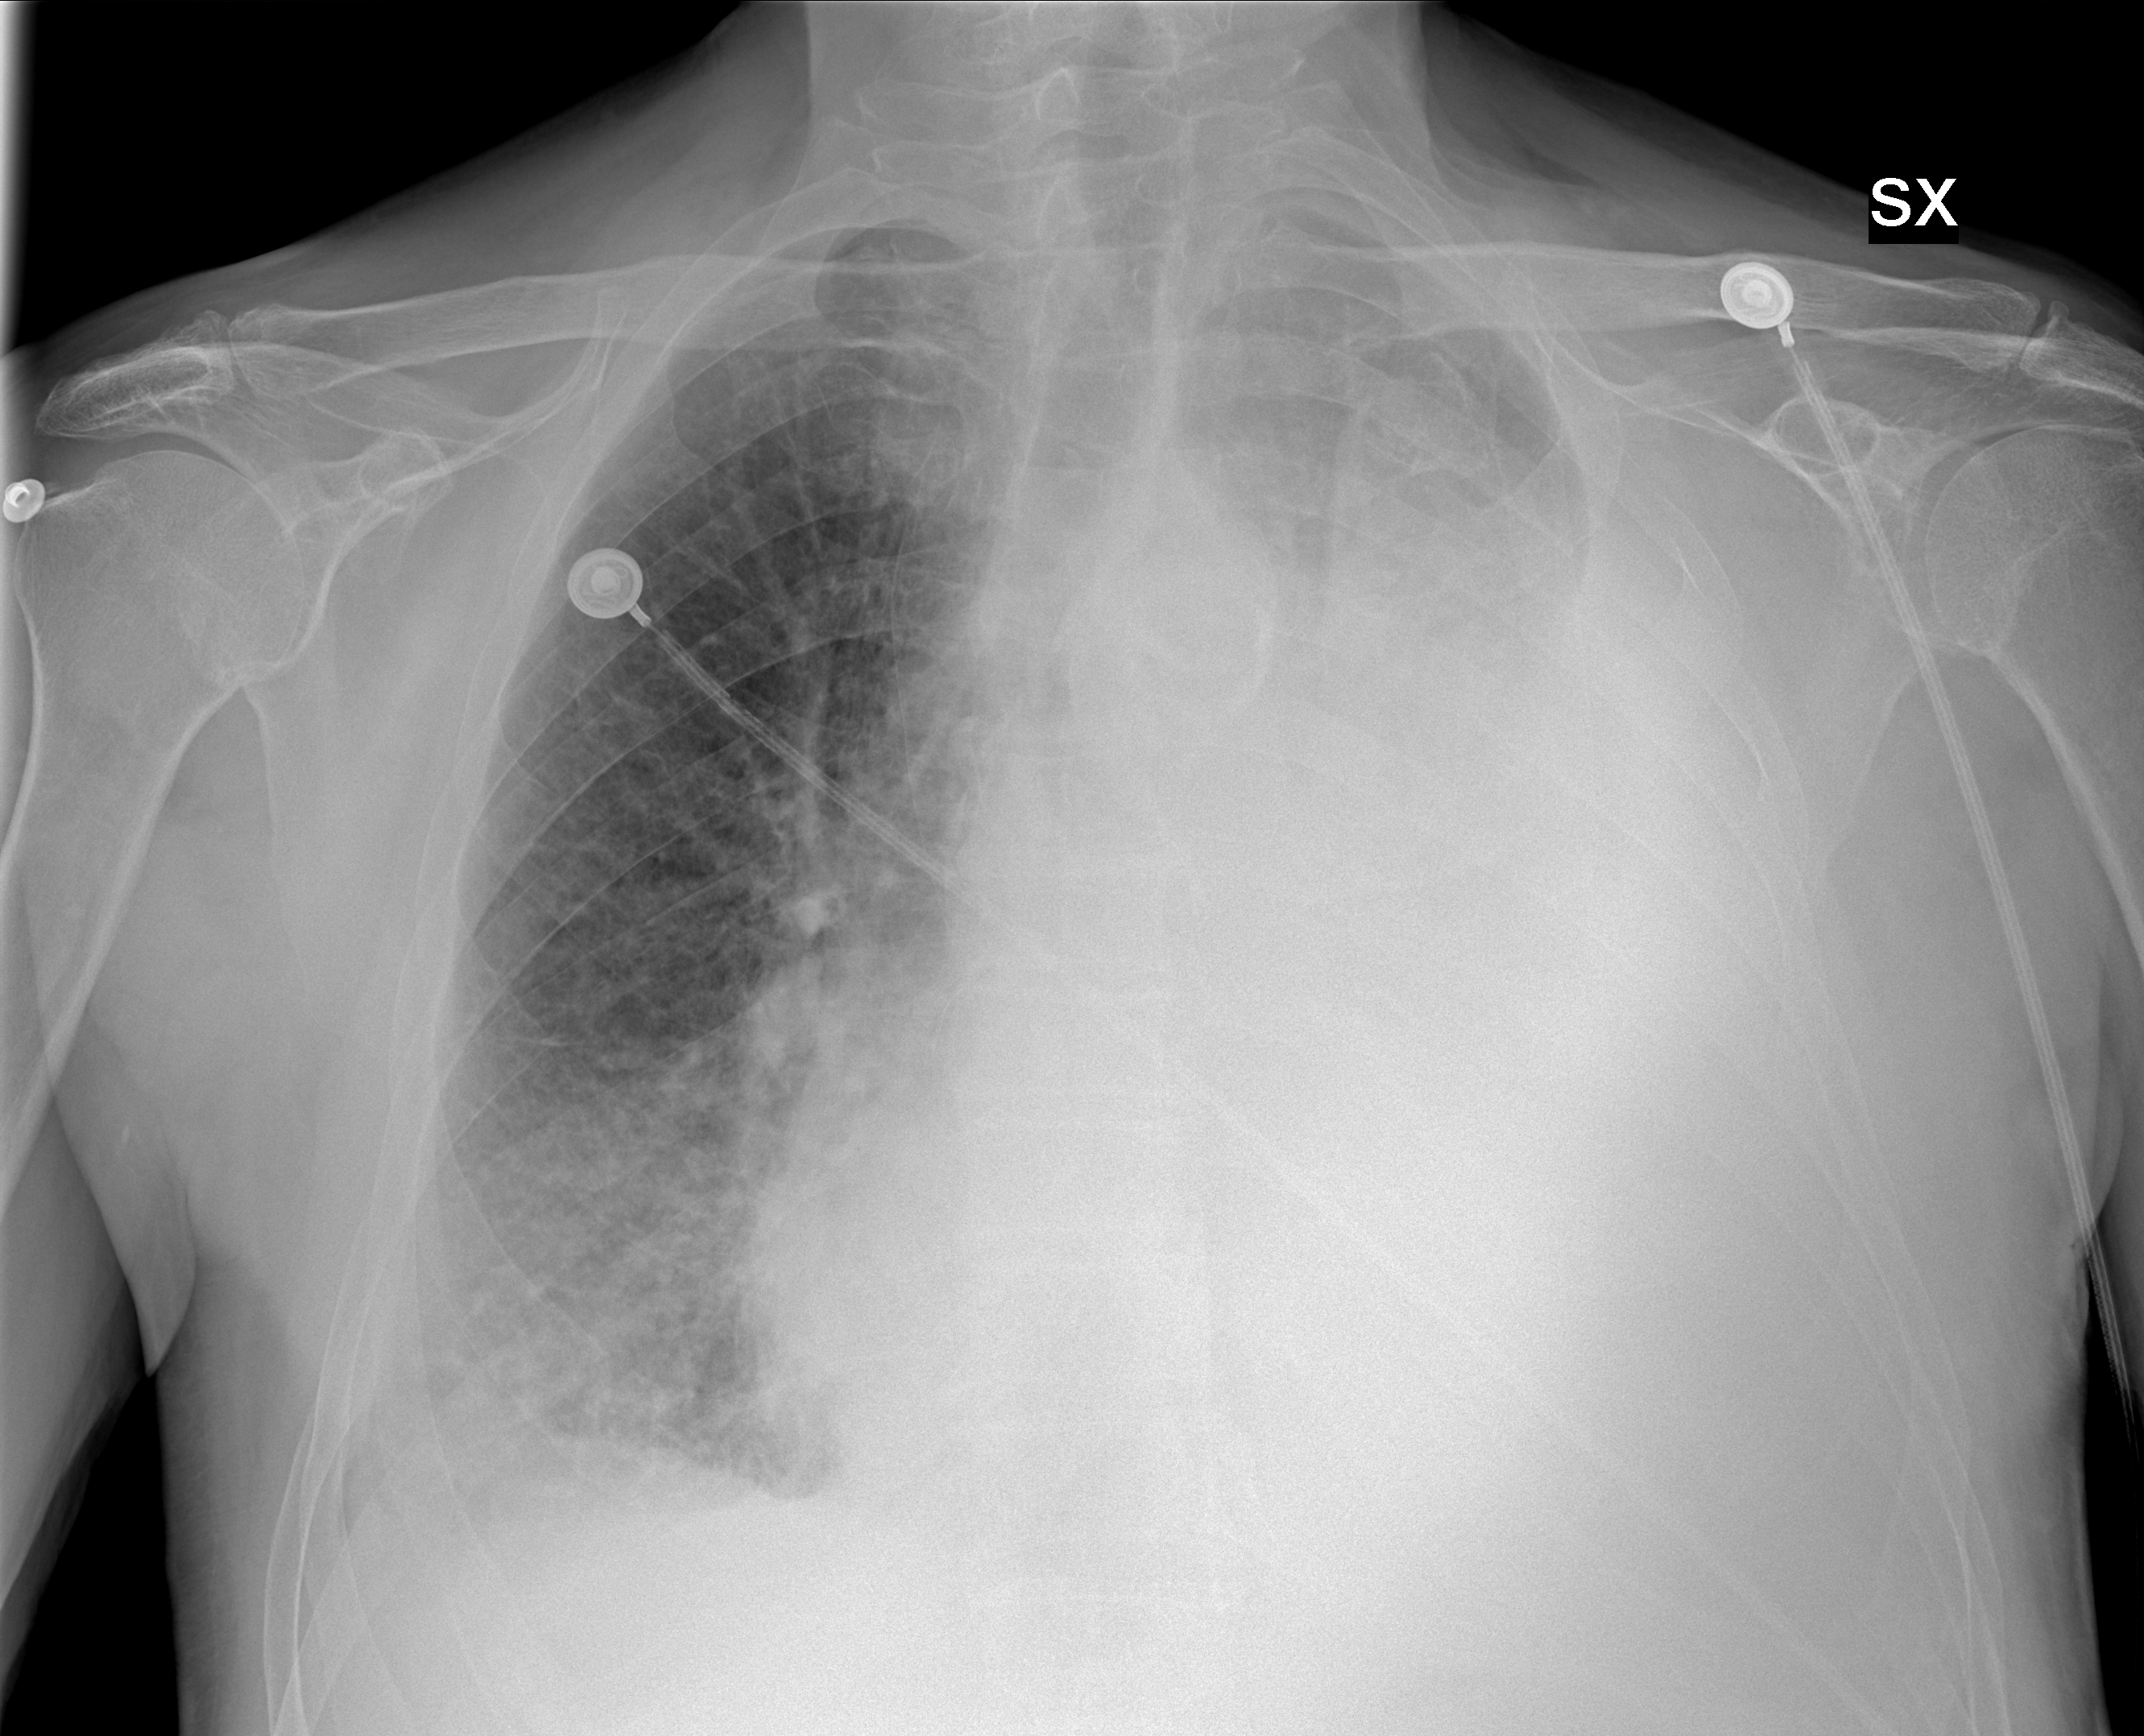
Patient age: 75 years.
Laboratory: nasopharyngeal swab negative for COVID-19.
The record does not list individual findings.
Examination: CXR
Projection: anteroposterior (AP)
Sex: male
Radiologist review: abnormal (finding recorded)